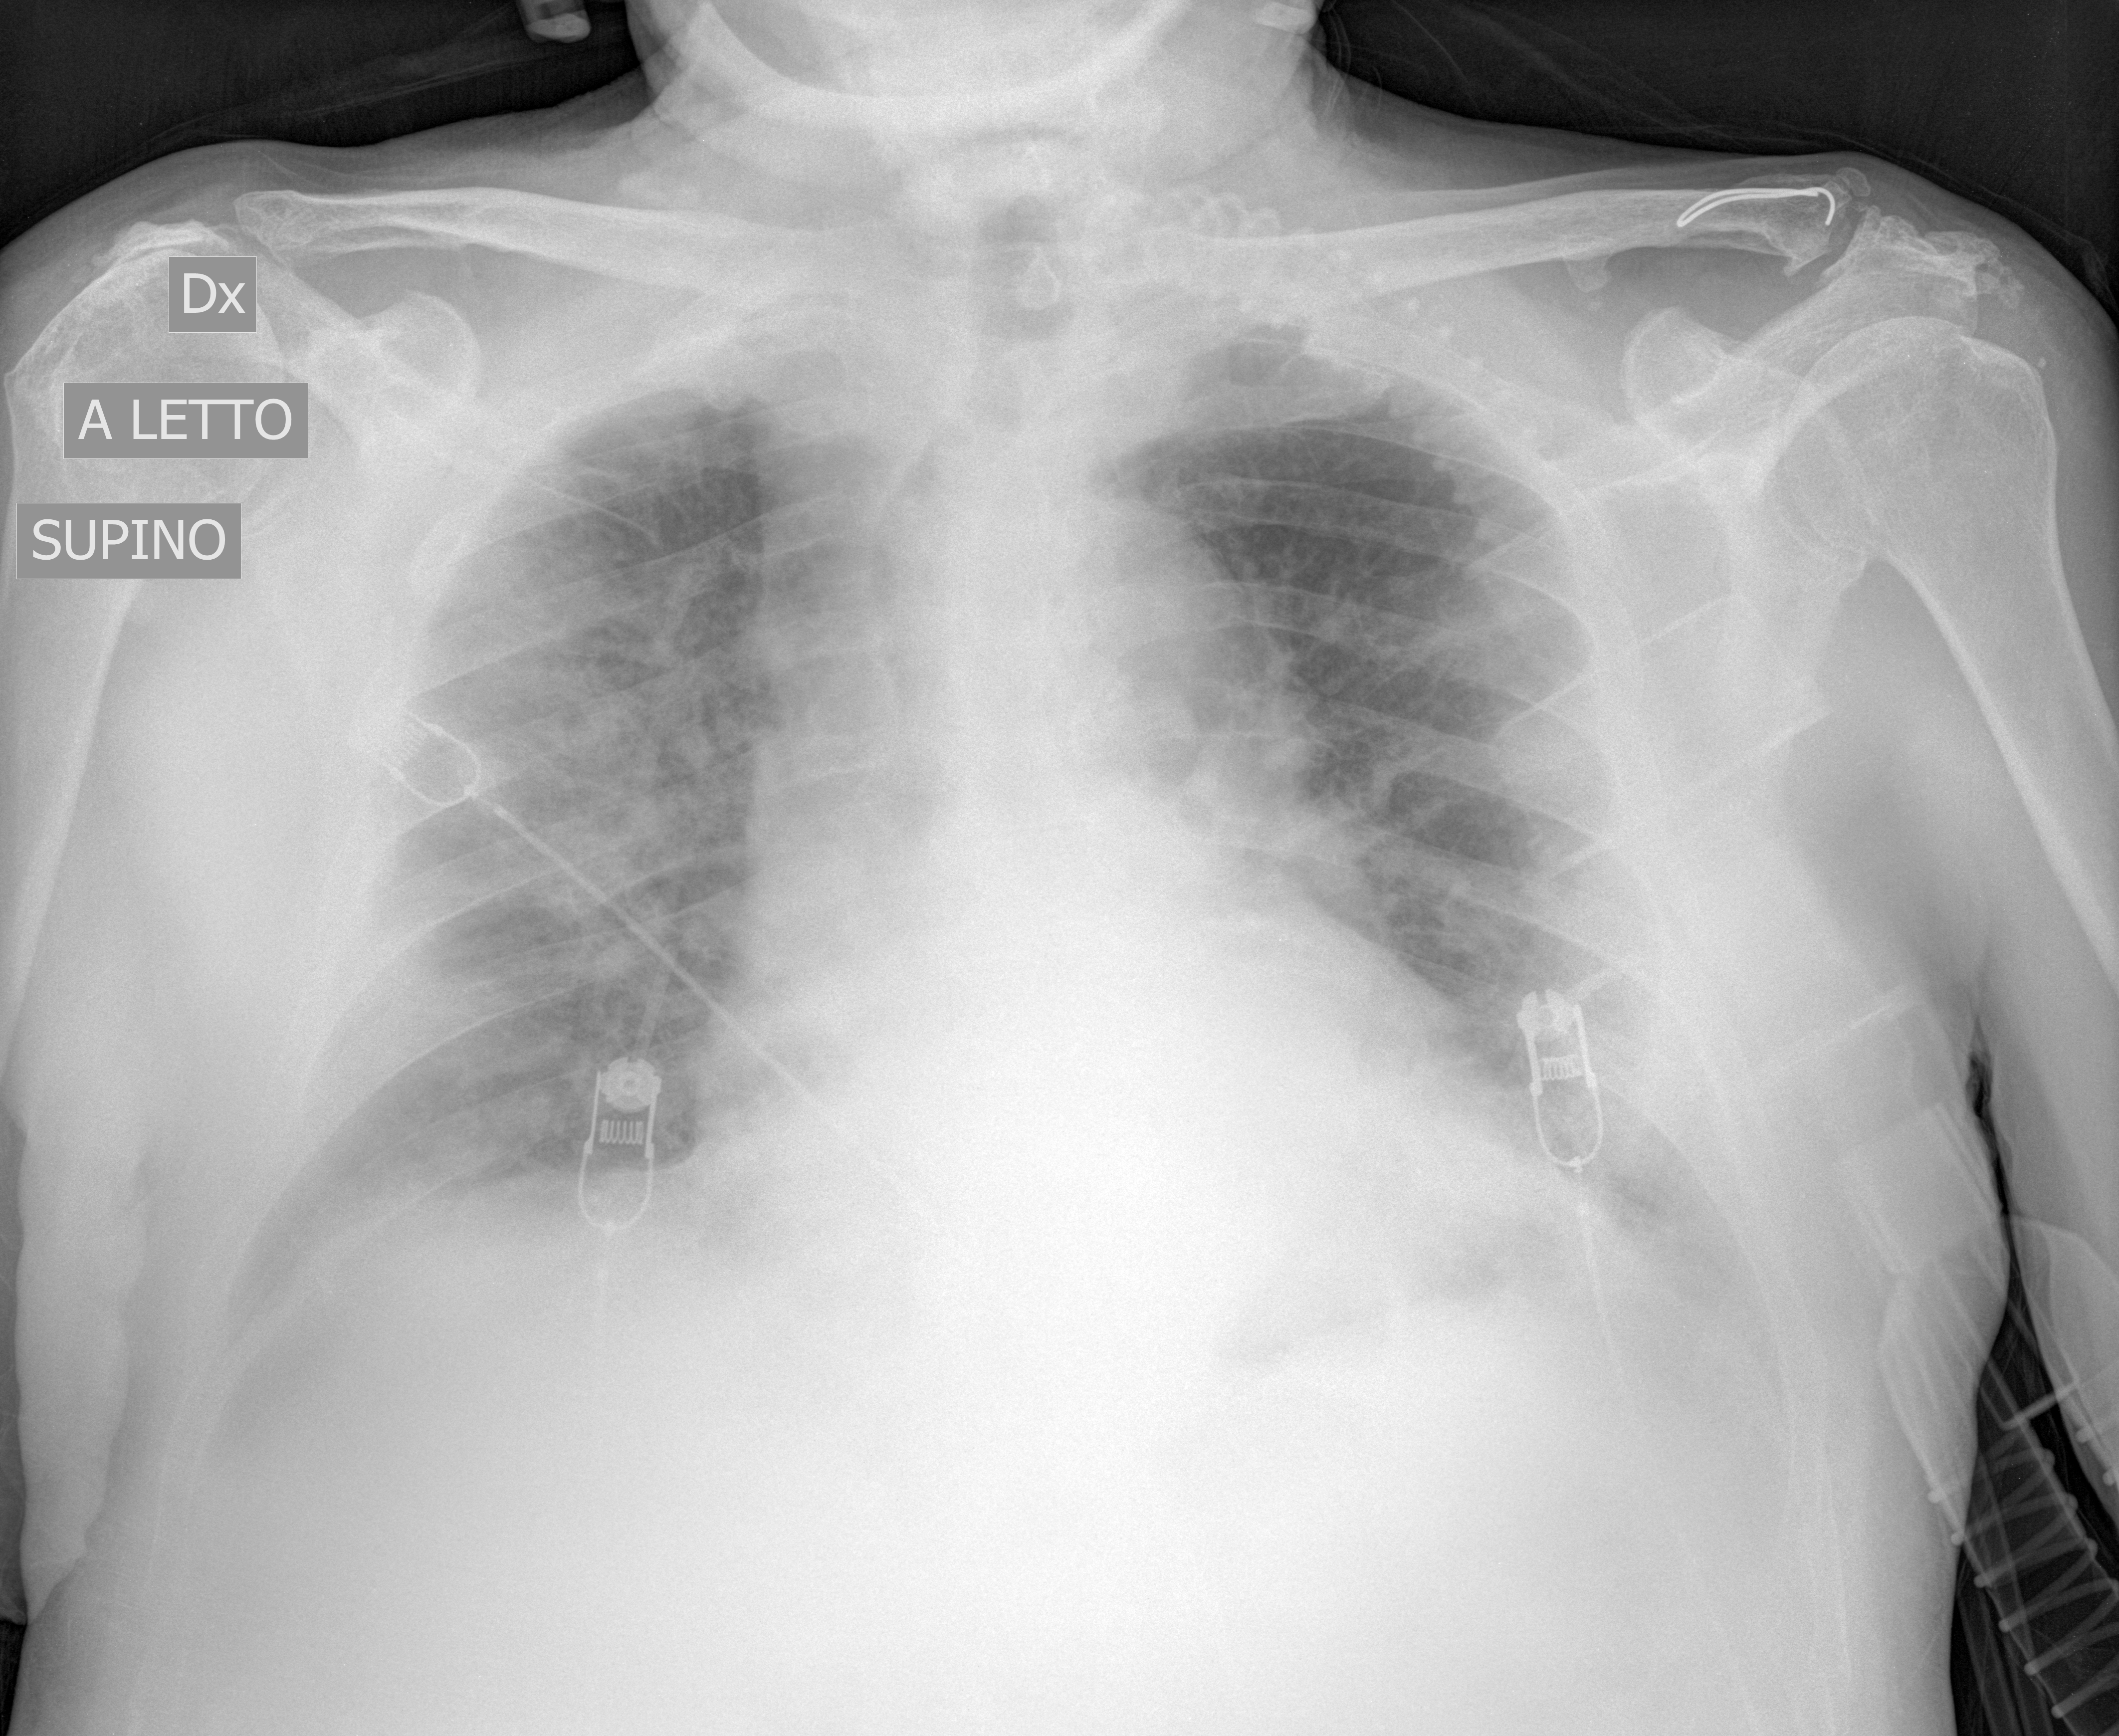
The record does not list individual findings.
Examination: chest radiograph, single AP (anteroposterior) view.
The patient's COVID-19 swab test came back positive.